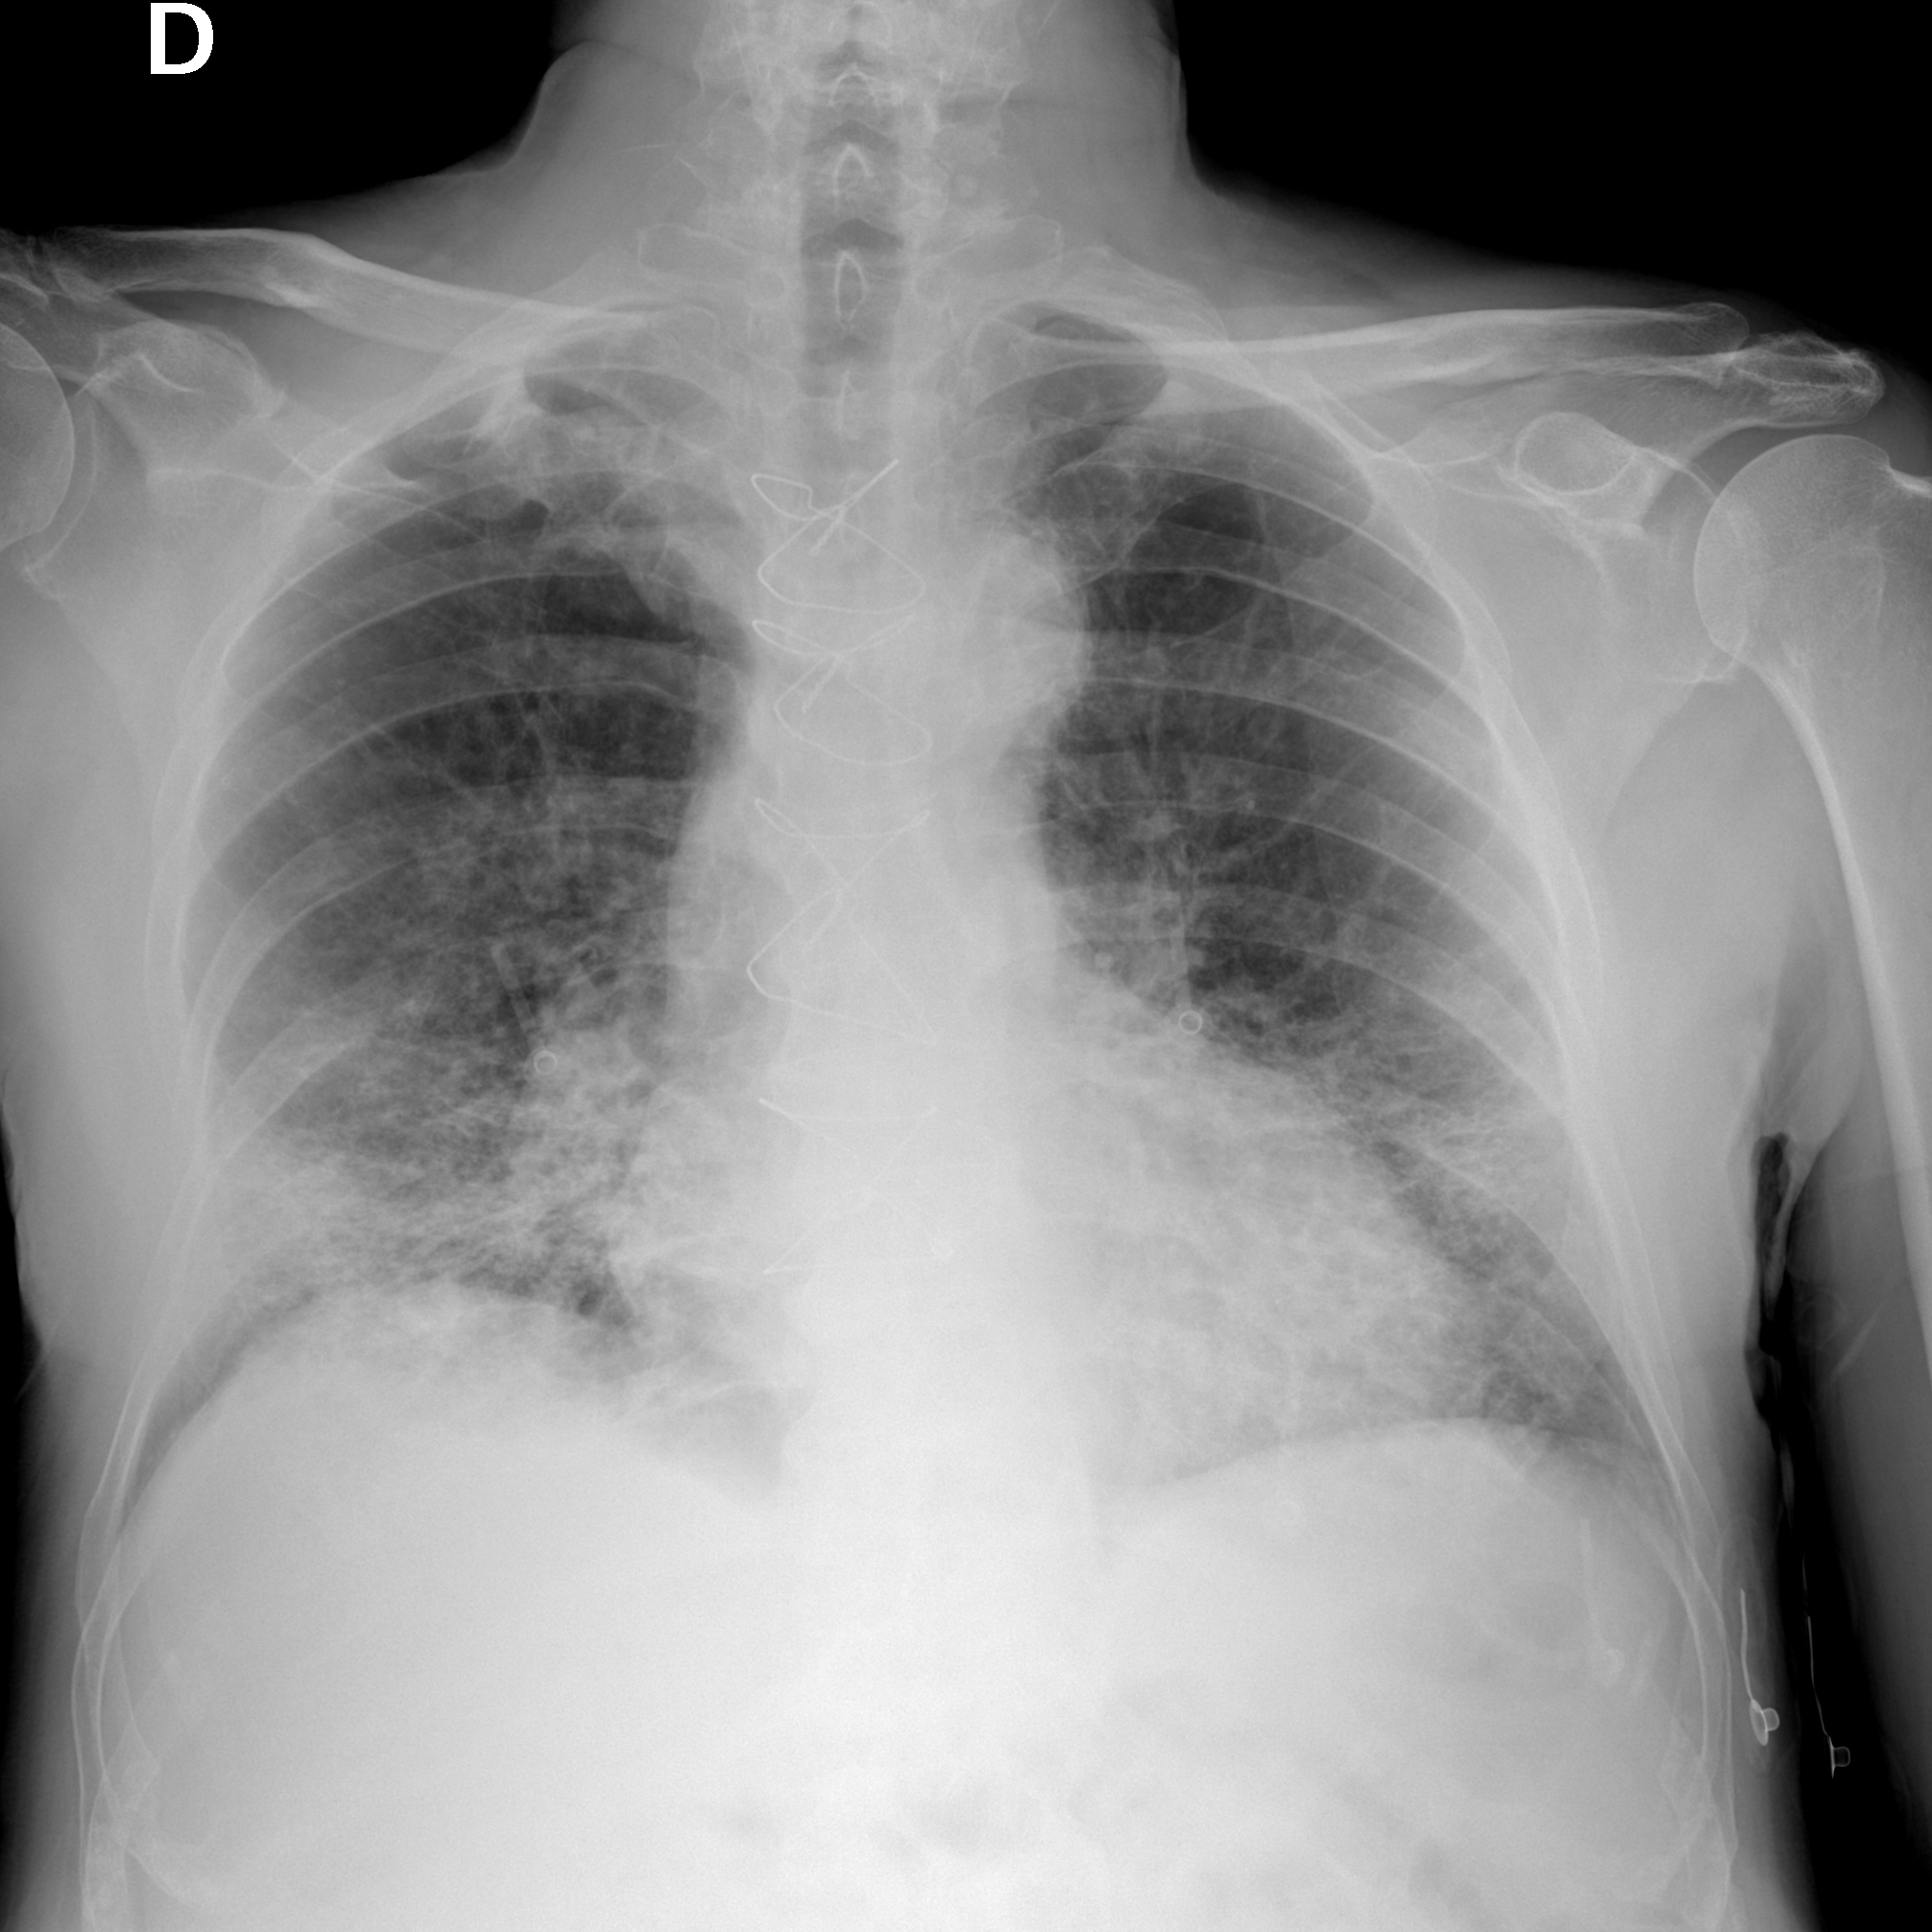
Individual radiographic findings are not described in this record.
This is a chest radiograph in the AP (anteroposterior) projection.
Laboratory testing of a nasopharyngeal swab was positive for SARS-CoV-2.